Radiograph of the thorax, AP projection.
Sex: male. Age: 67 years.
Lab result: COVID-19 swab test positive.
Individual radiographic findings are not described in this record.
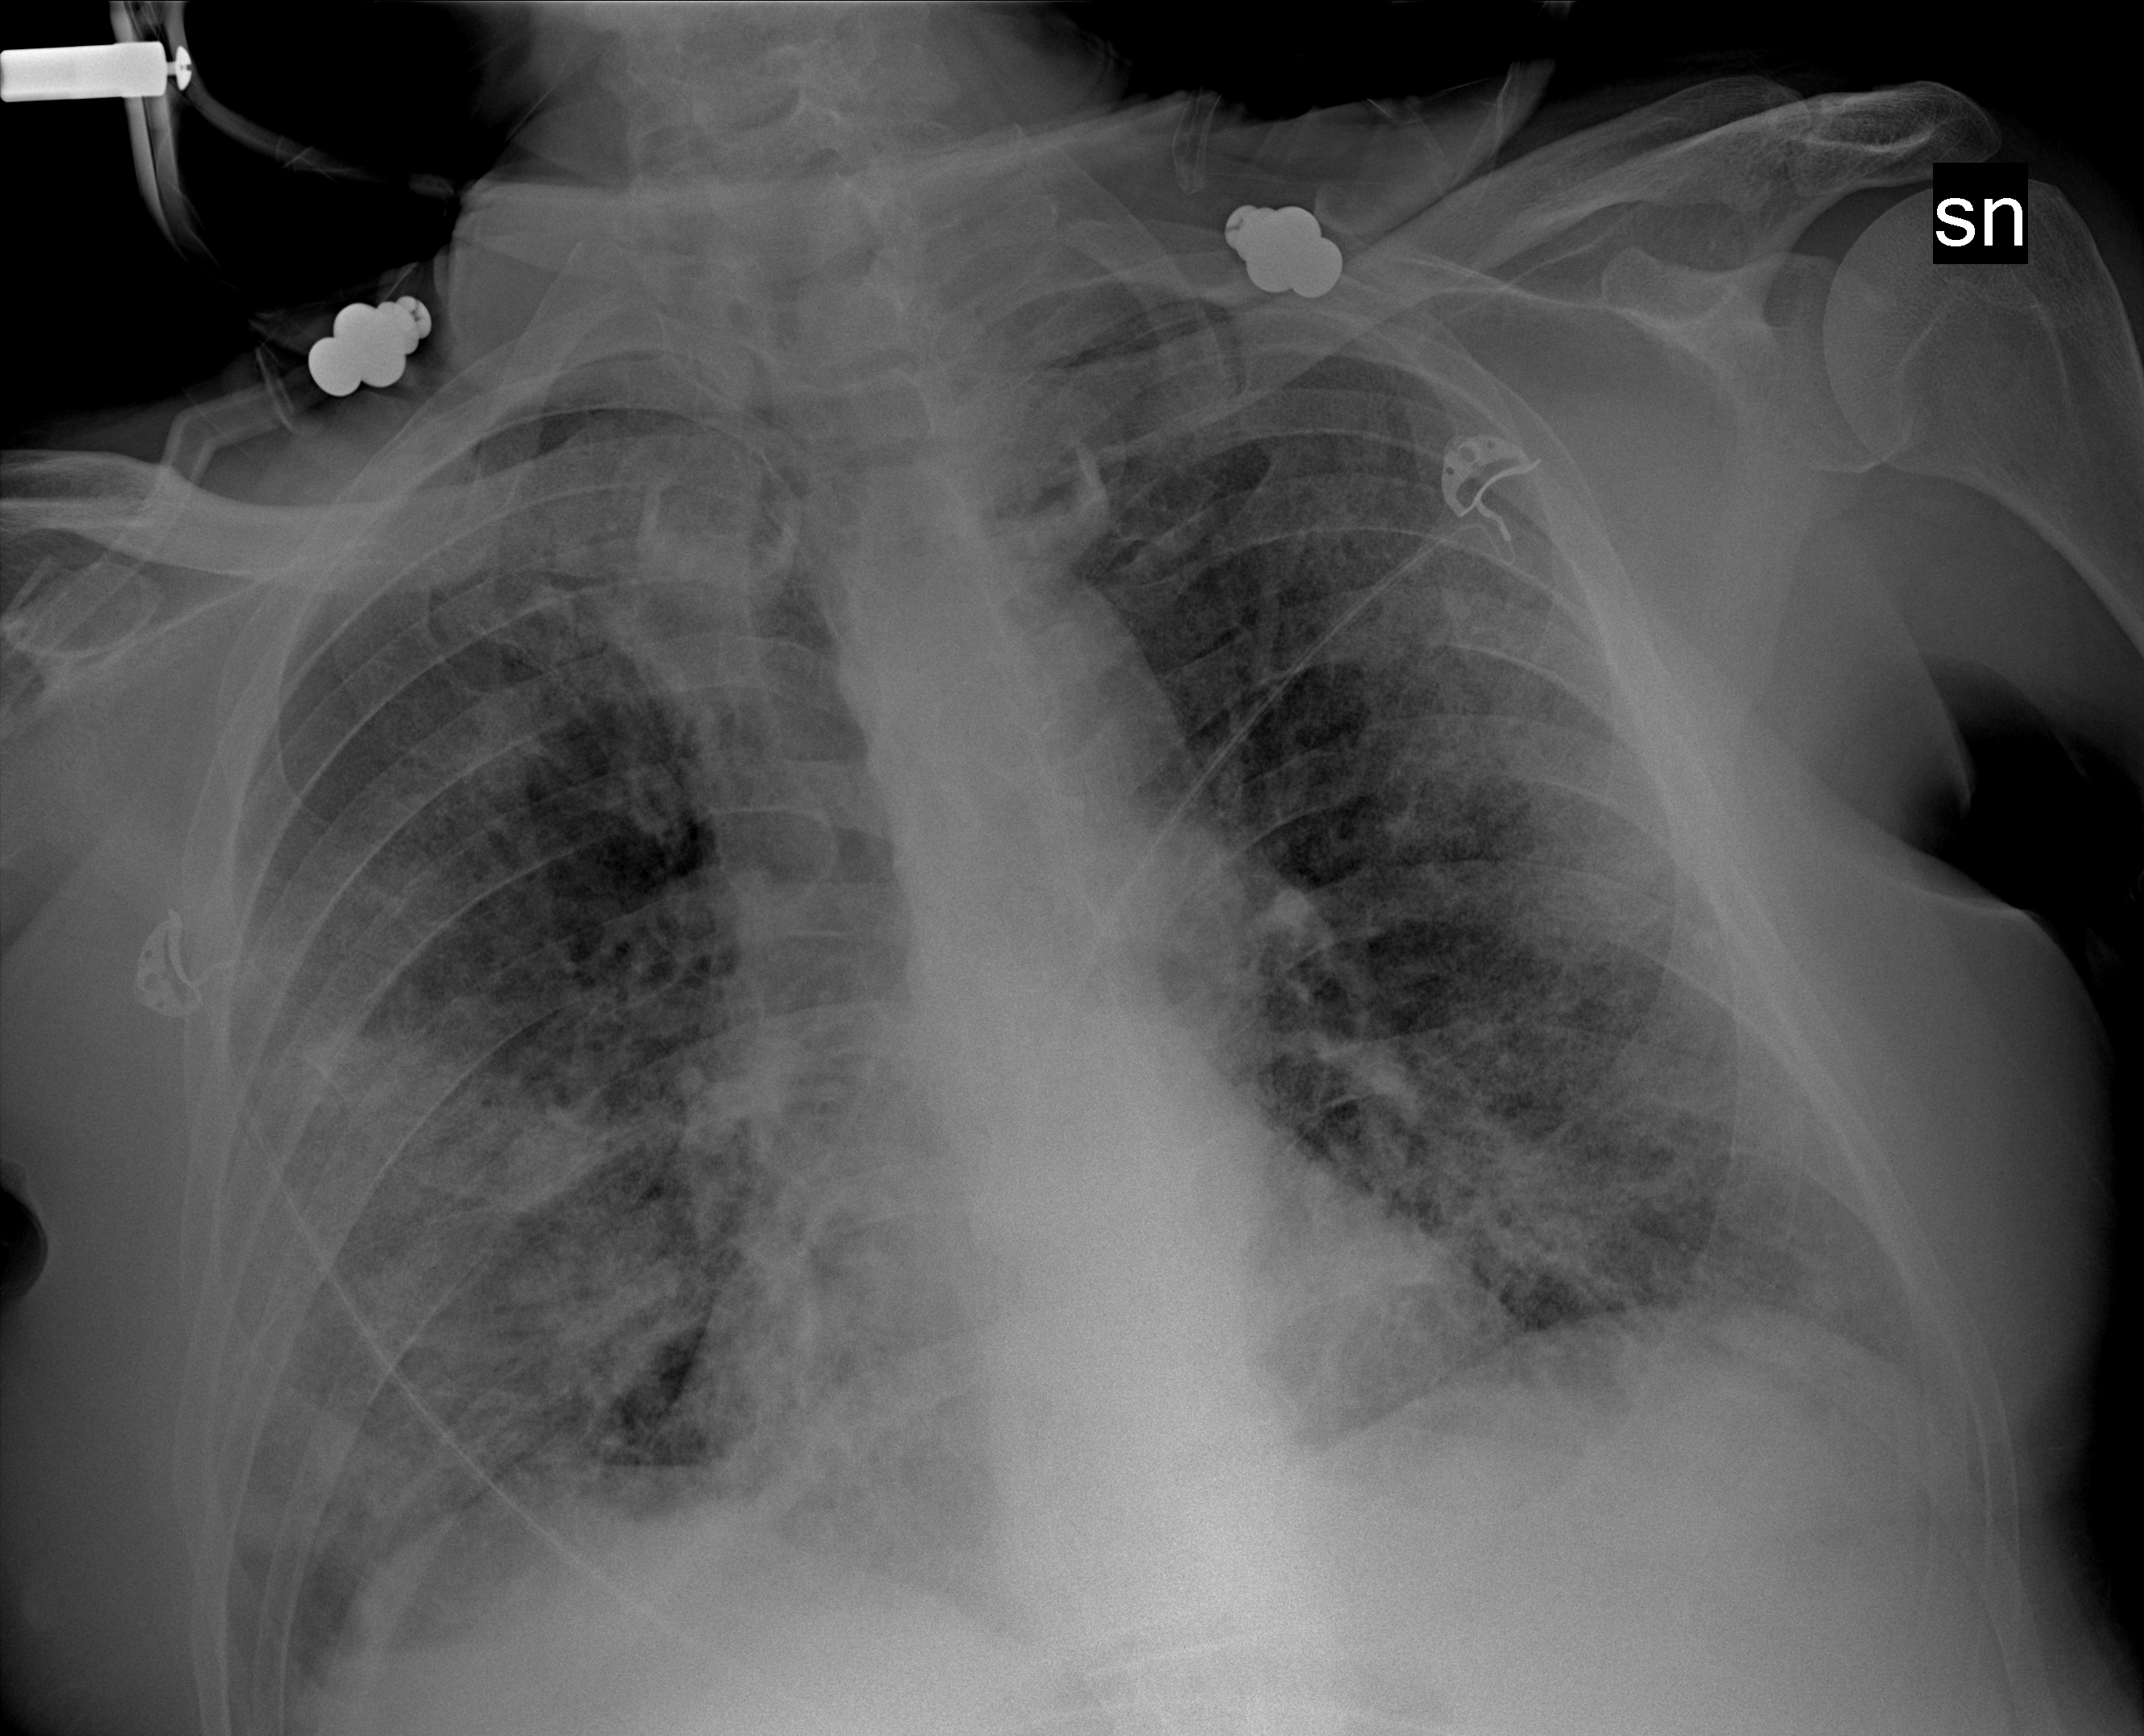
On radiologist review, at least one radiological finding was present.